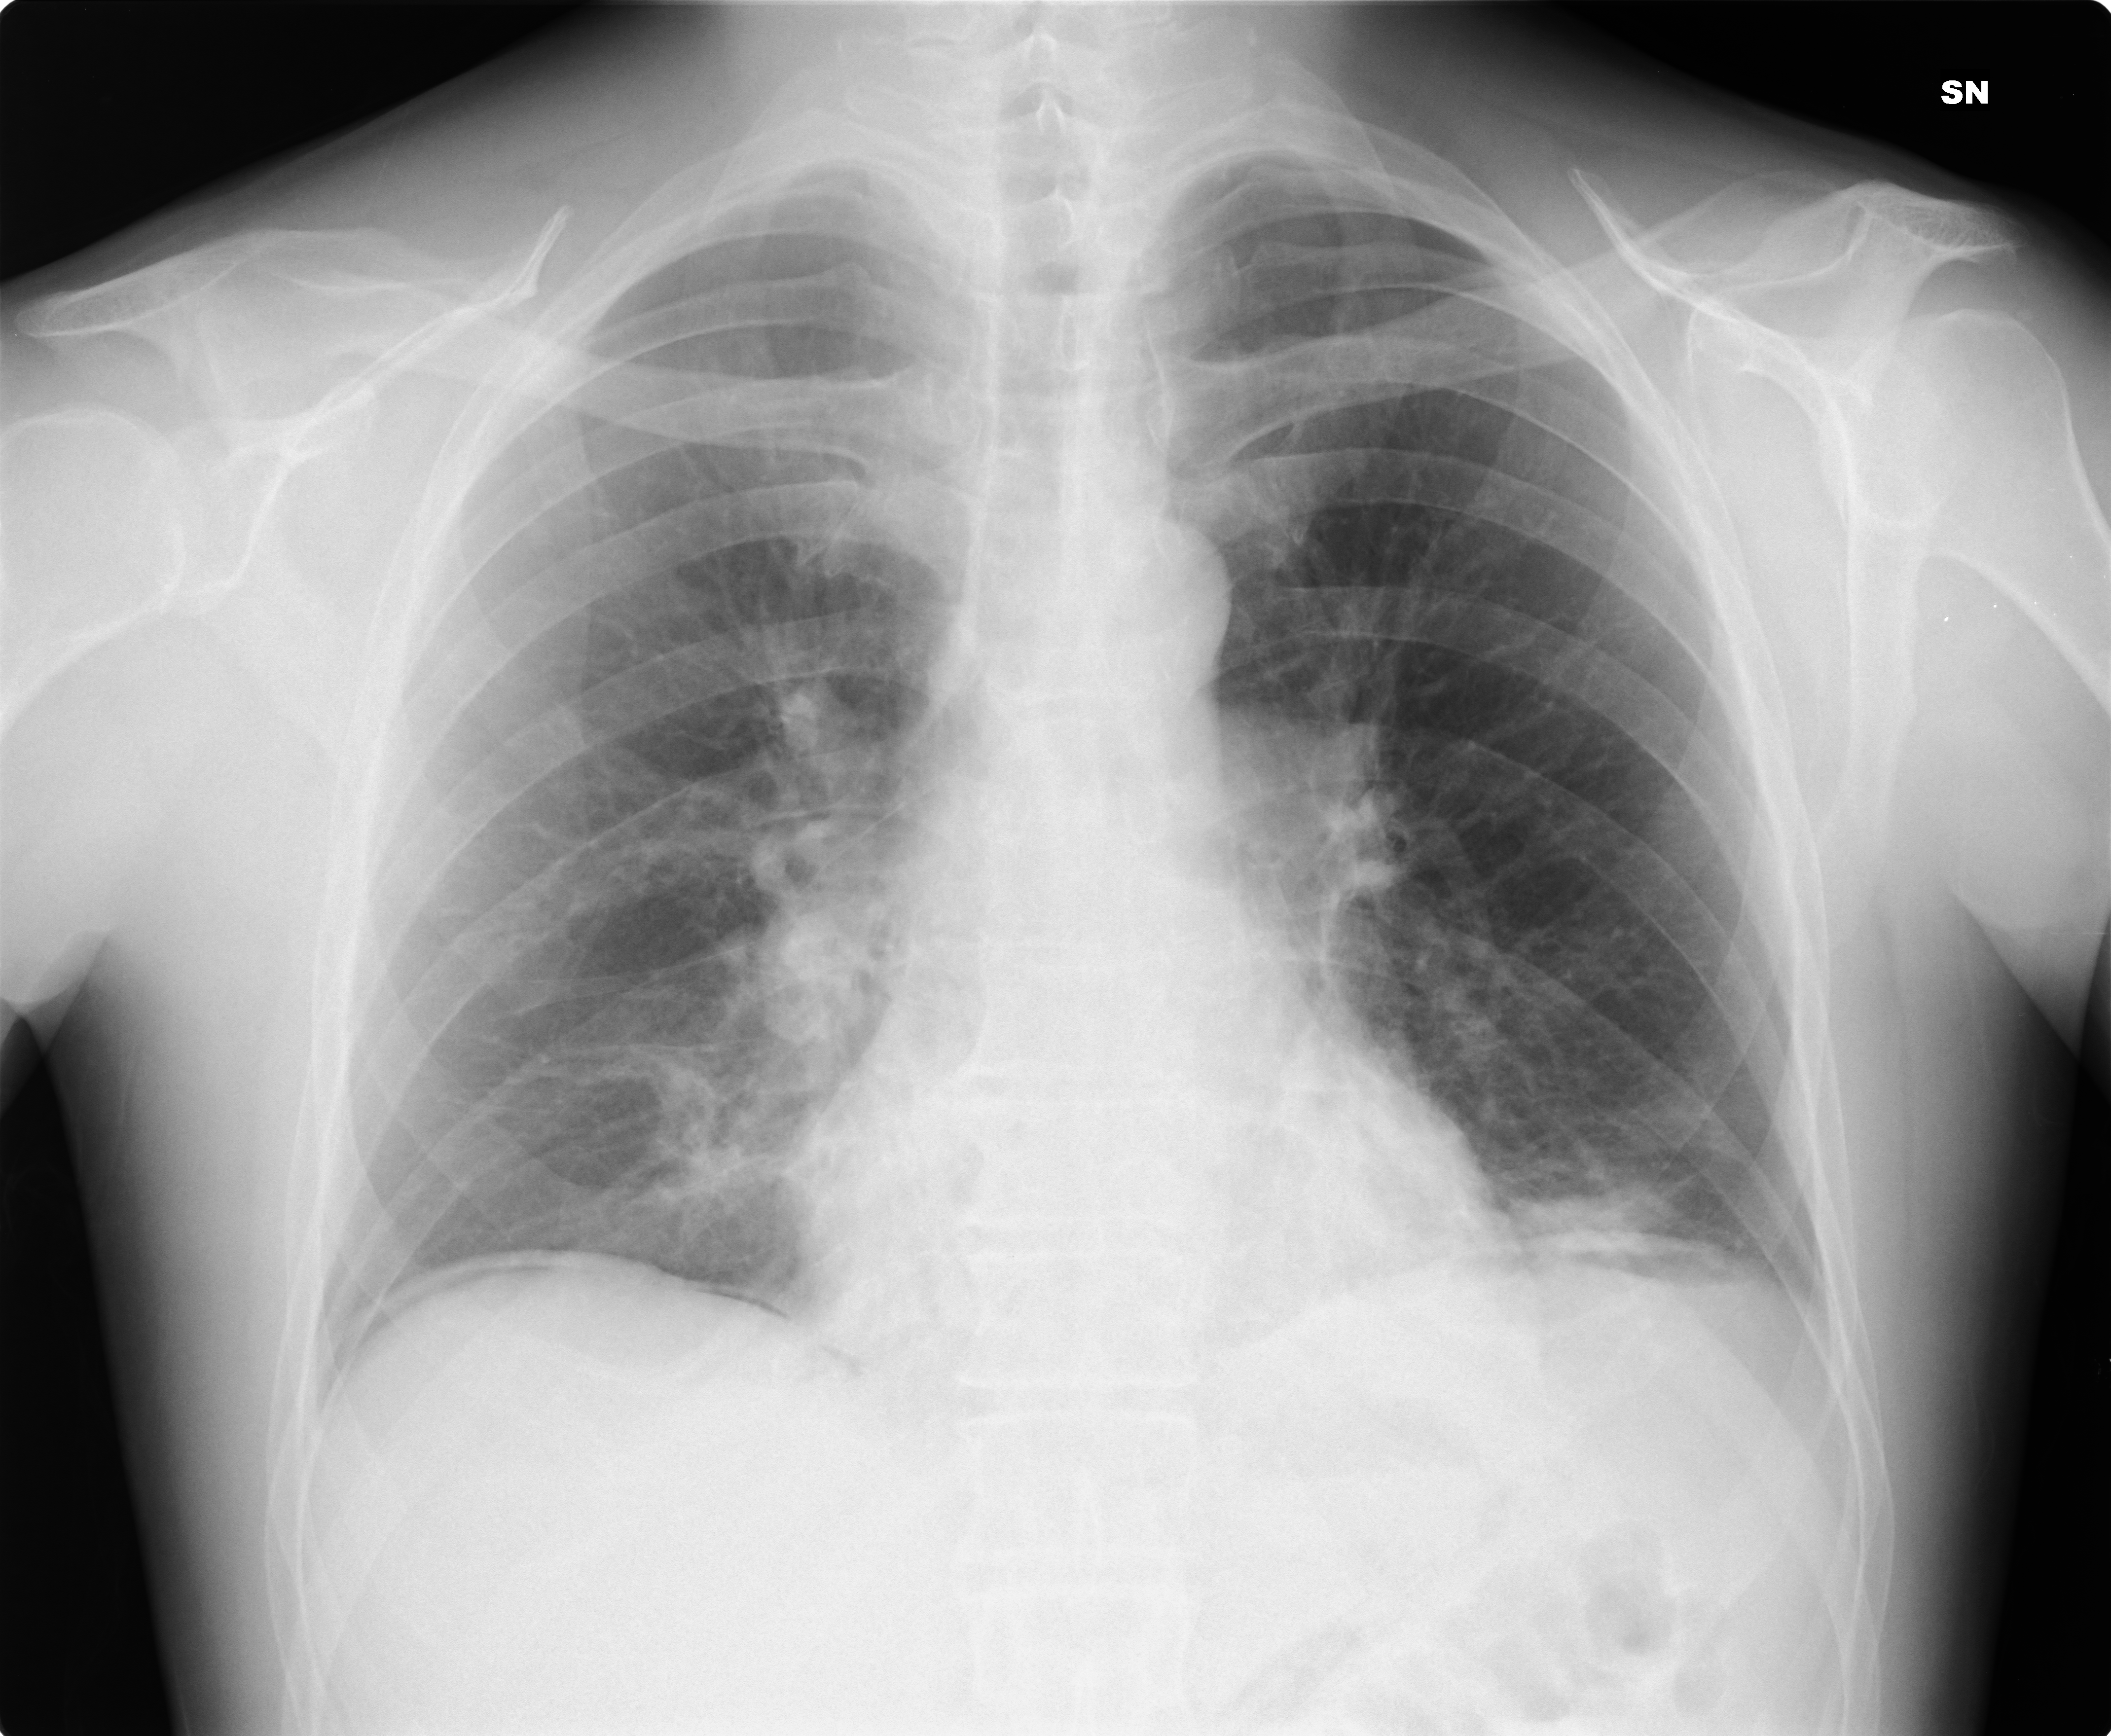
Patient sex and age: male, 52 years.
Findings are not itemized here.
This is a radiograph of the chest.
The nasopharyngeal swab was negative for SARS-CoV-2.
Radiologists recorded an abnormal finding.